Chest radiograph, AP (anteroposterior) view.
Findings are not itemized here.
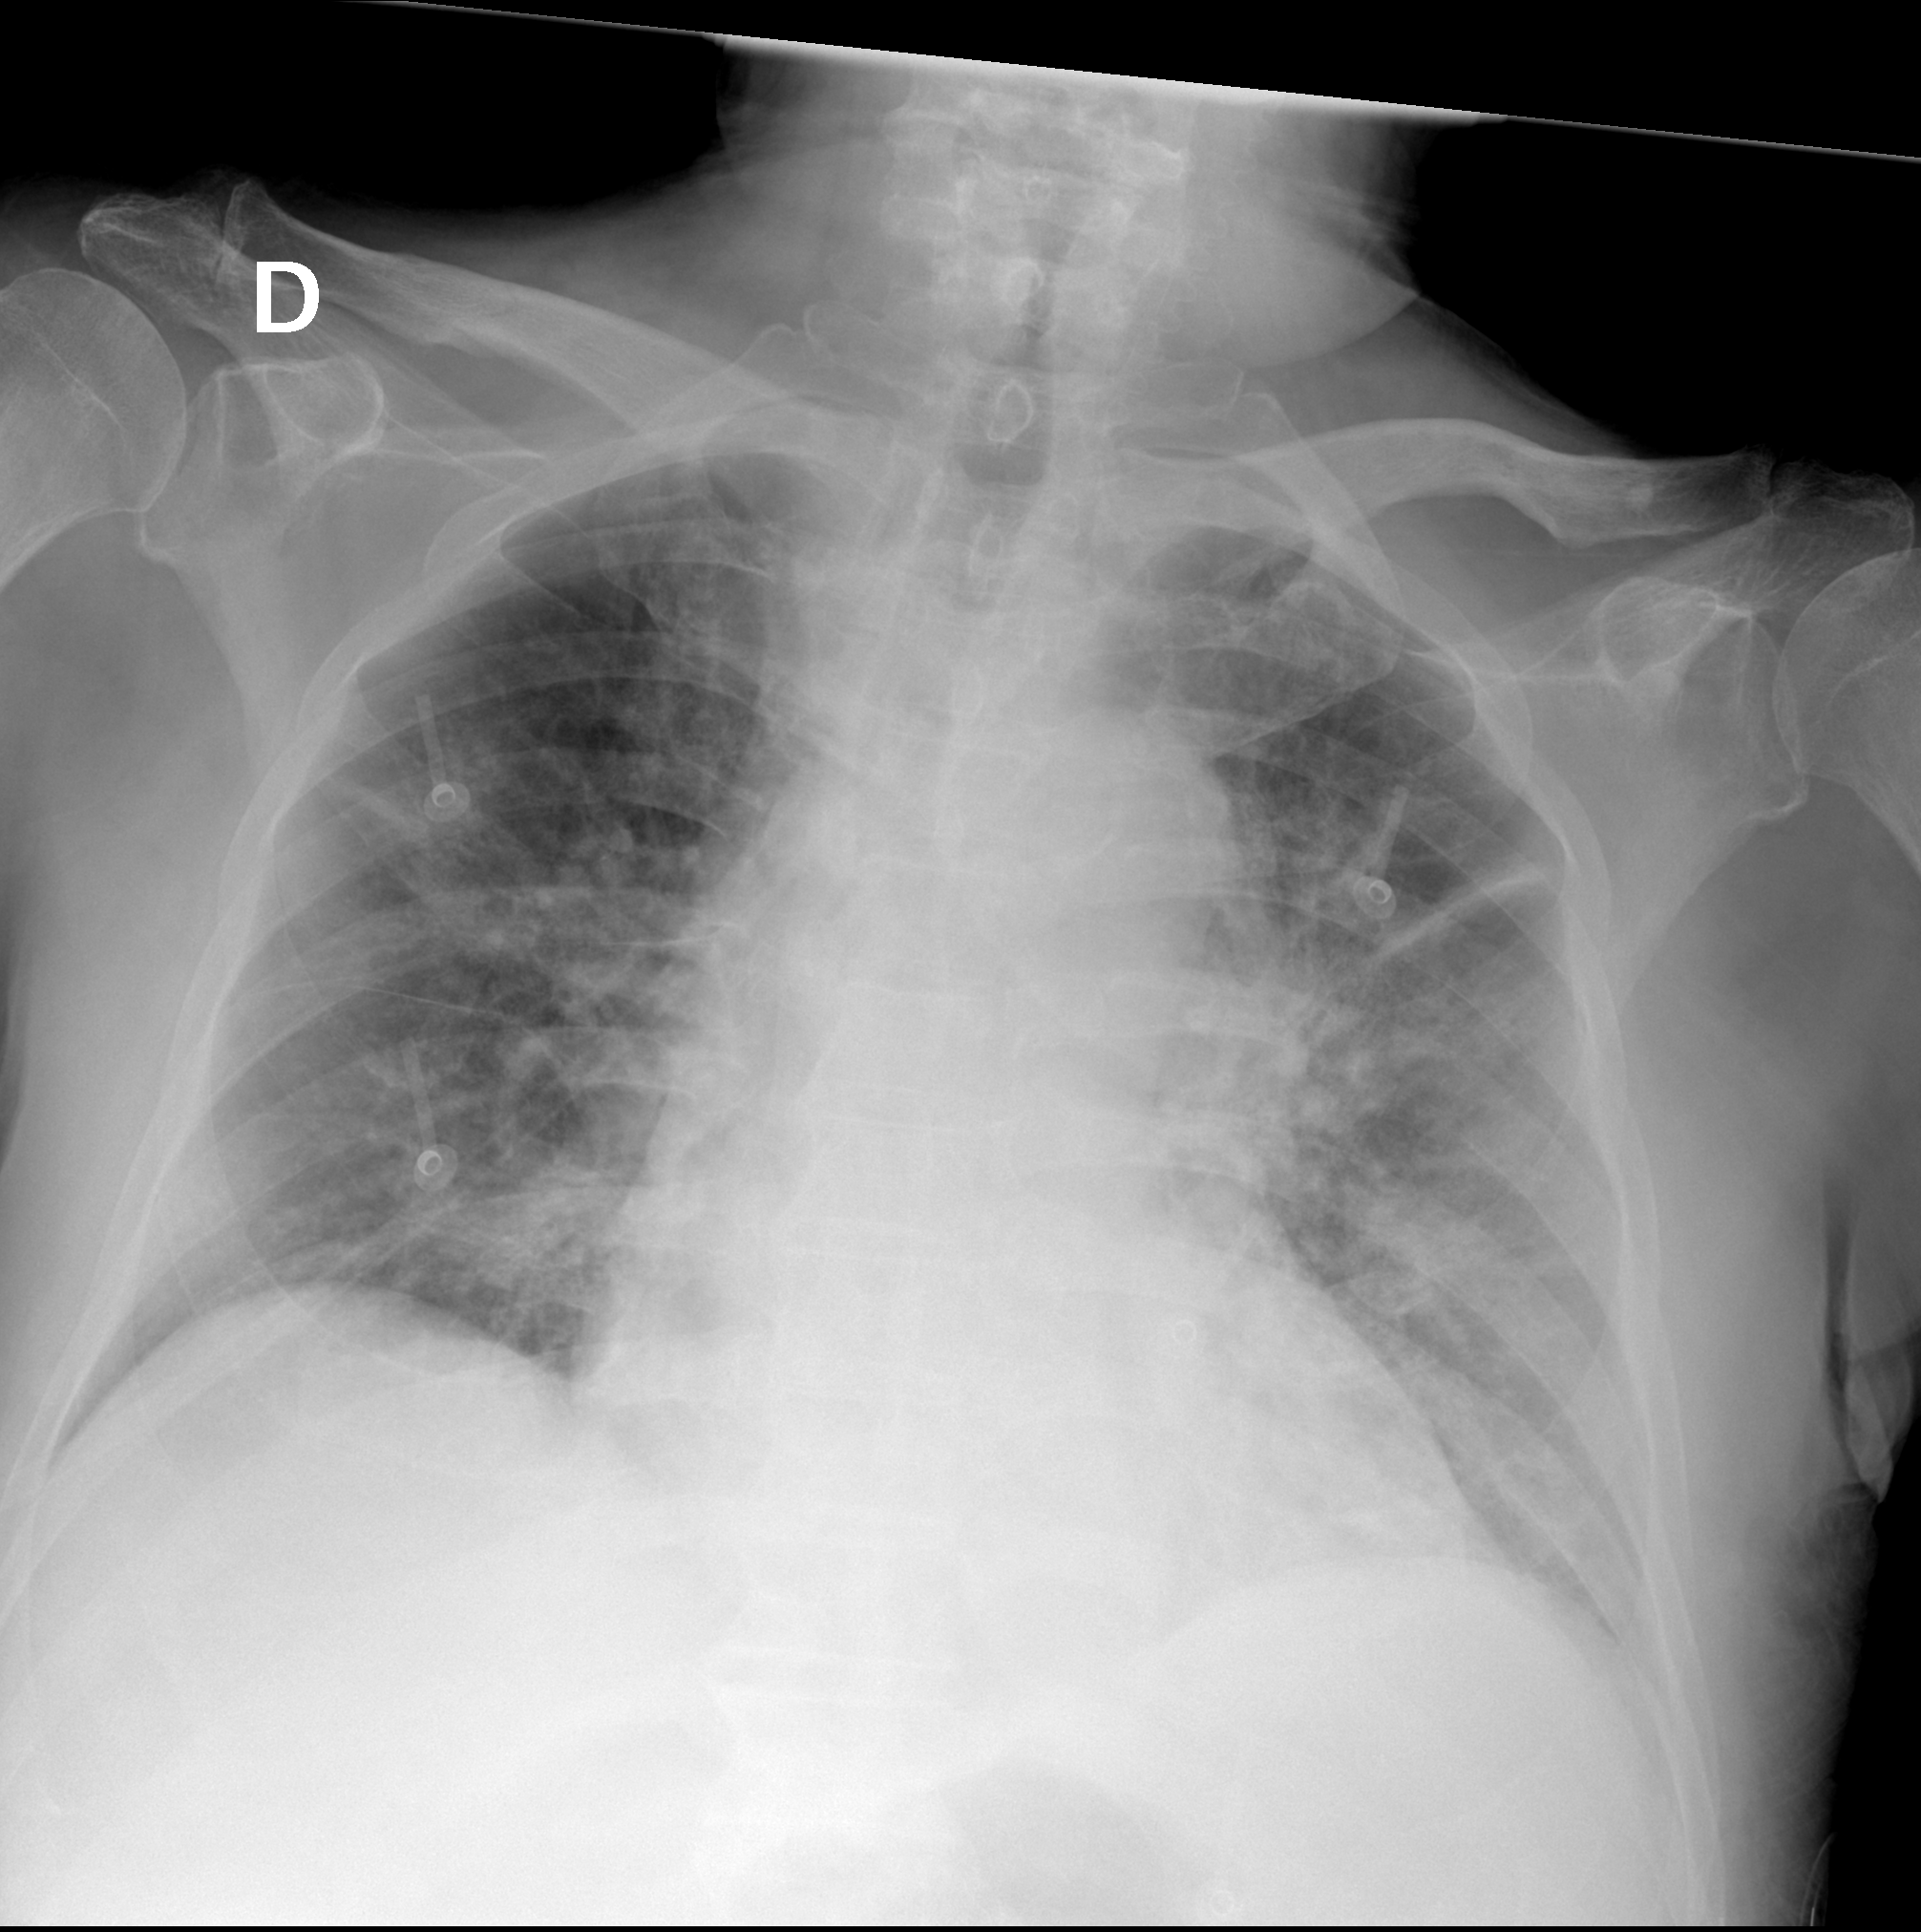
The patient's COVID-19 swab test came back positive.